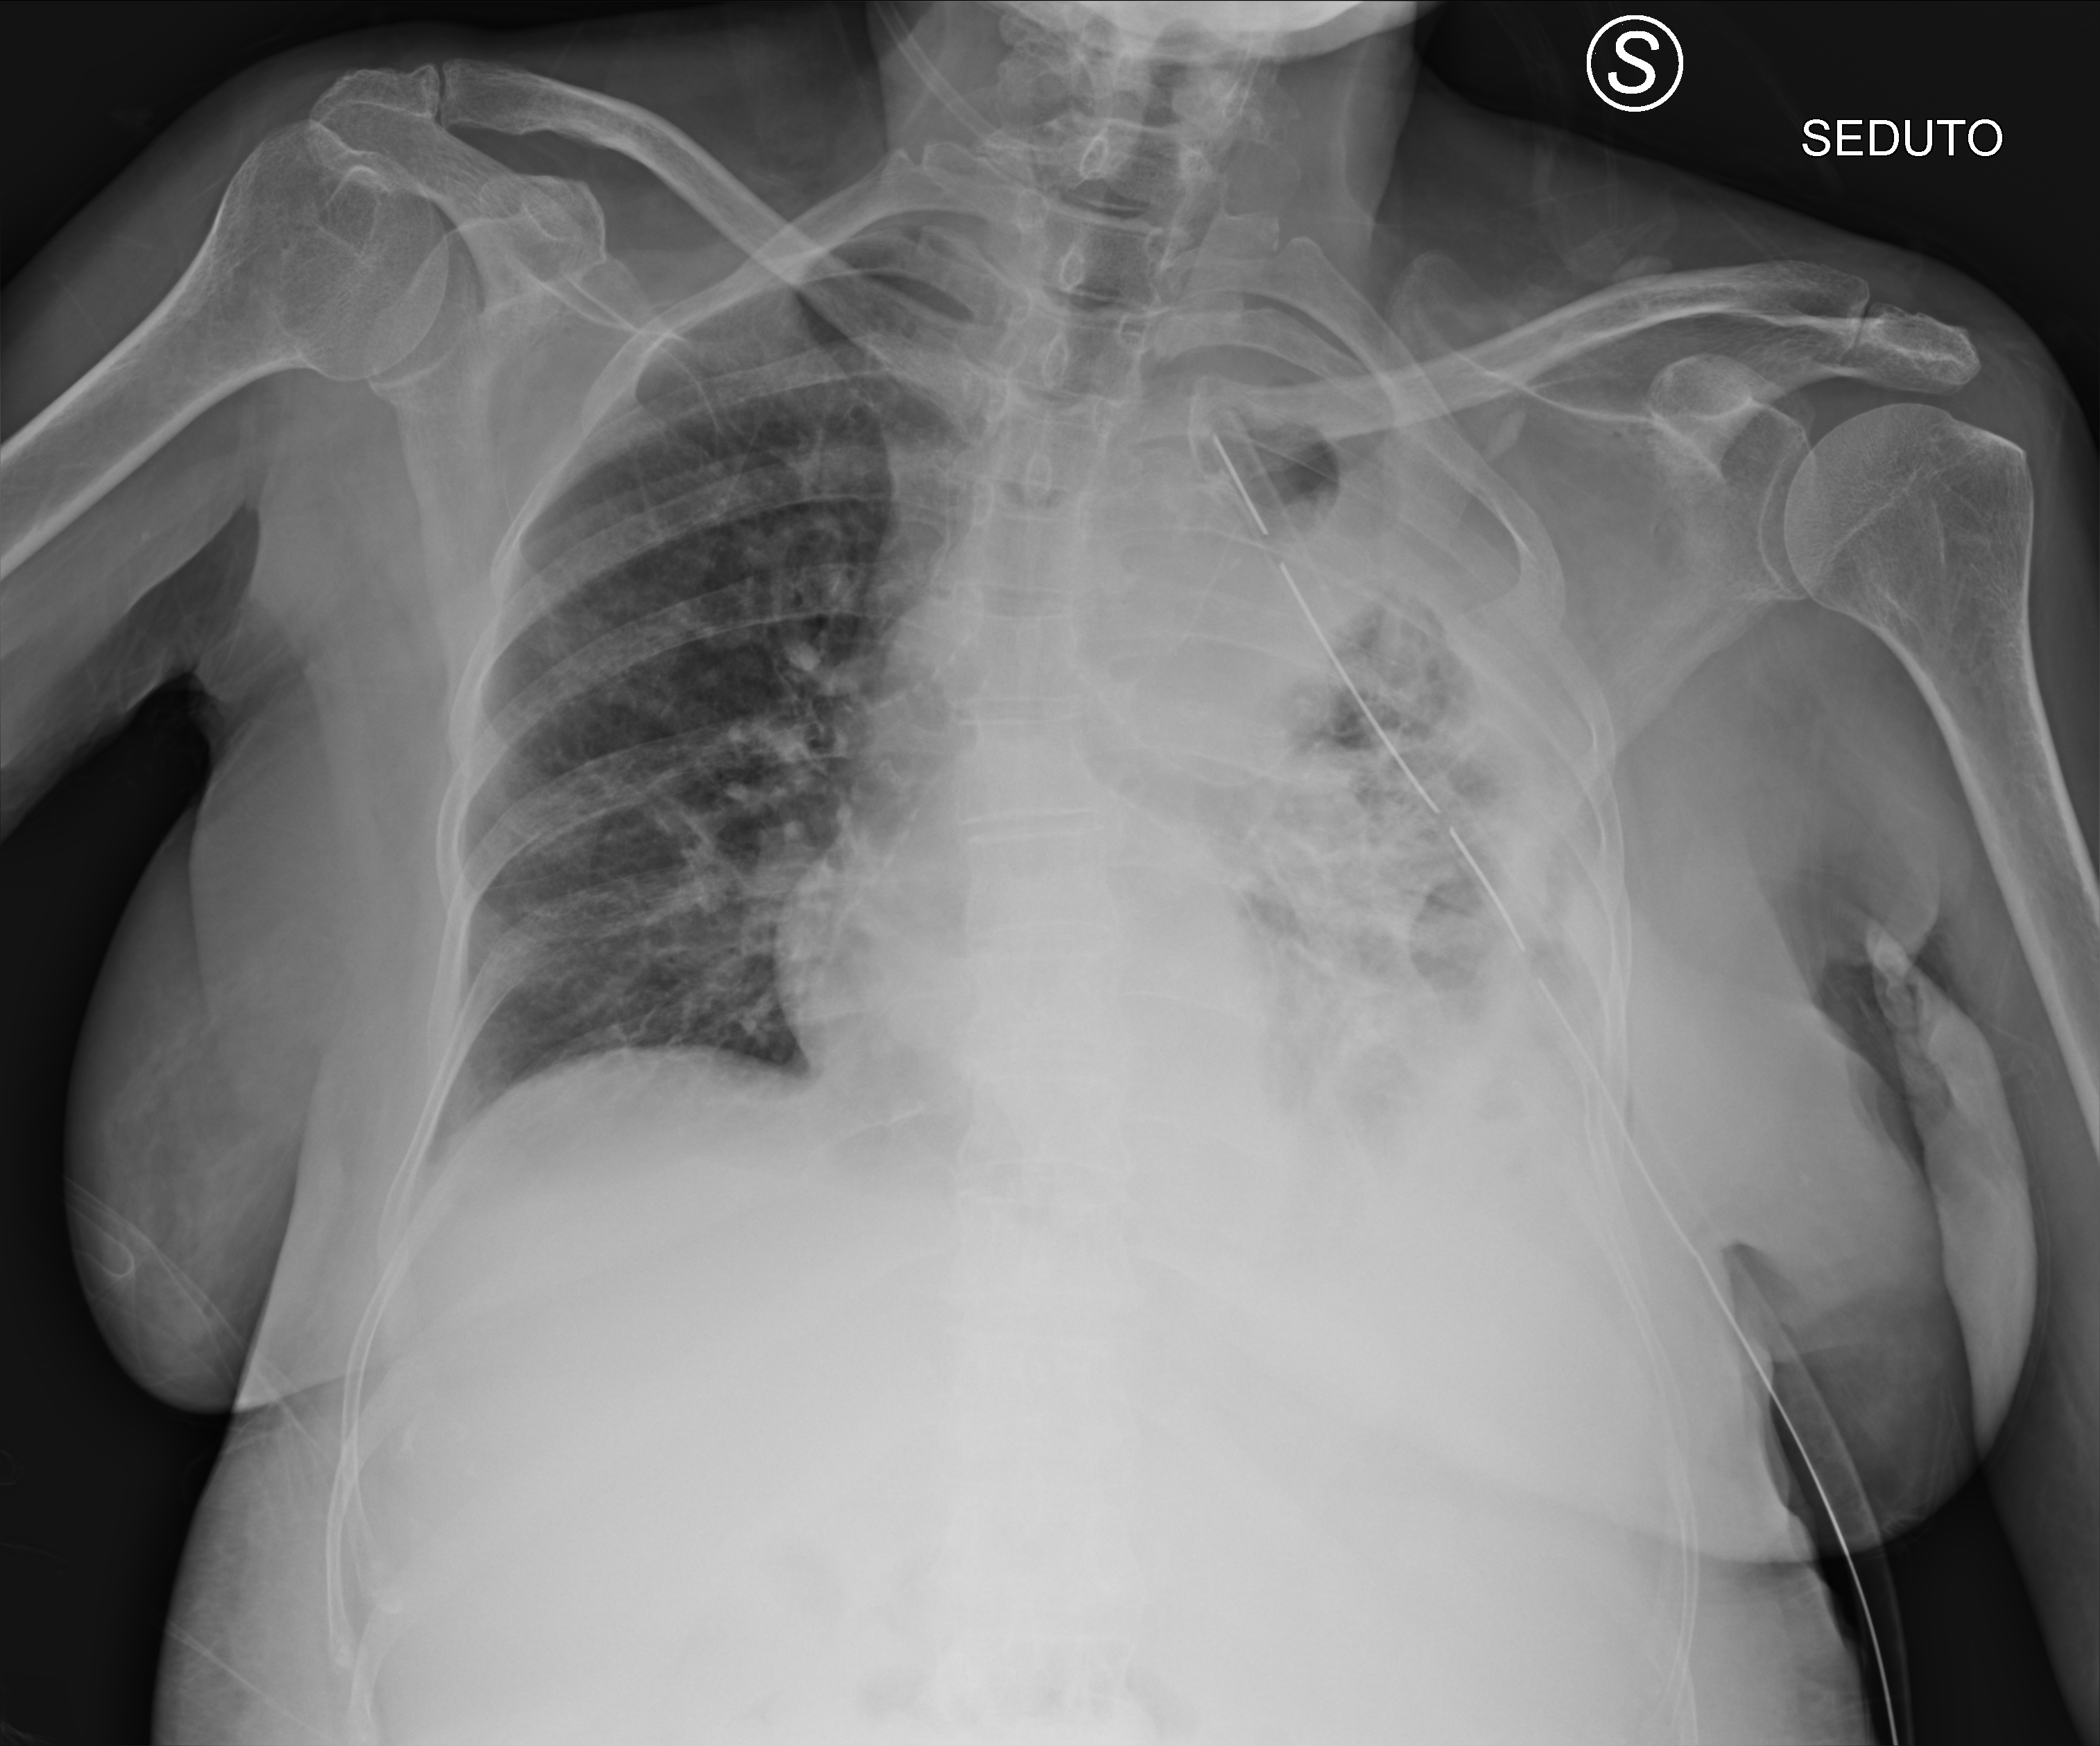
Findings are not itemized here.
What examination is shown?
Plain film of the chest, AP view.
The patient's COVID-19 swab test came back negative.
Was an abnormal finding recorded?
Yes. A radiological abnormality was recorded.